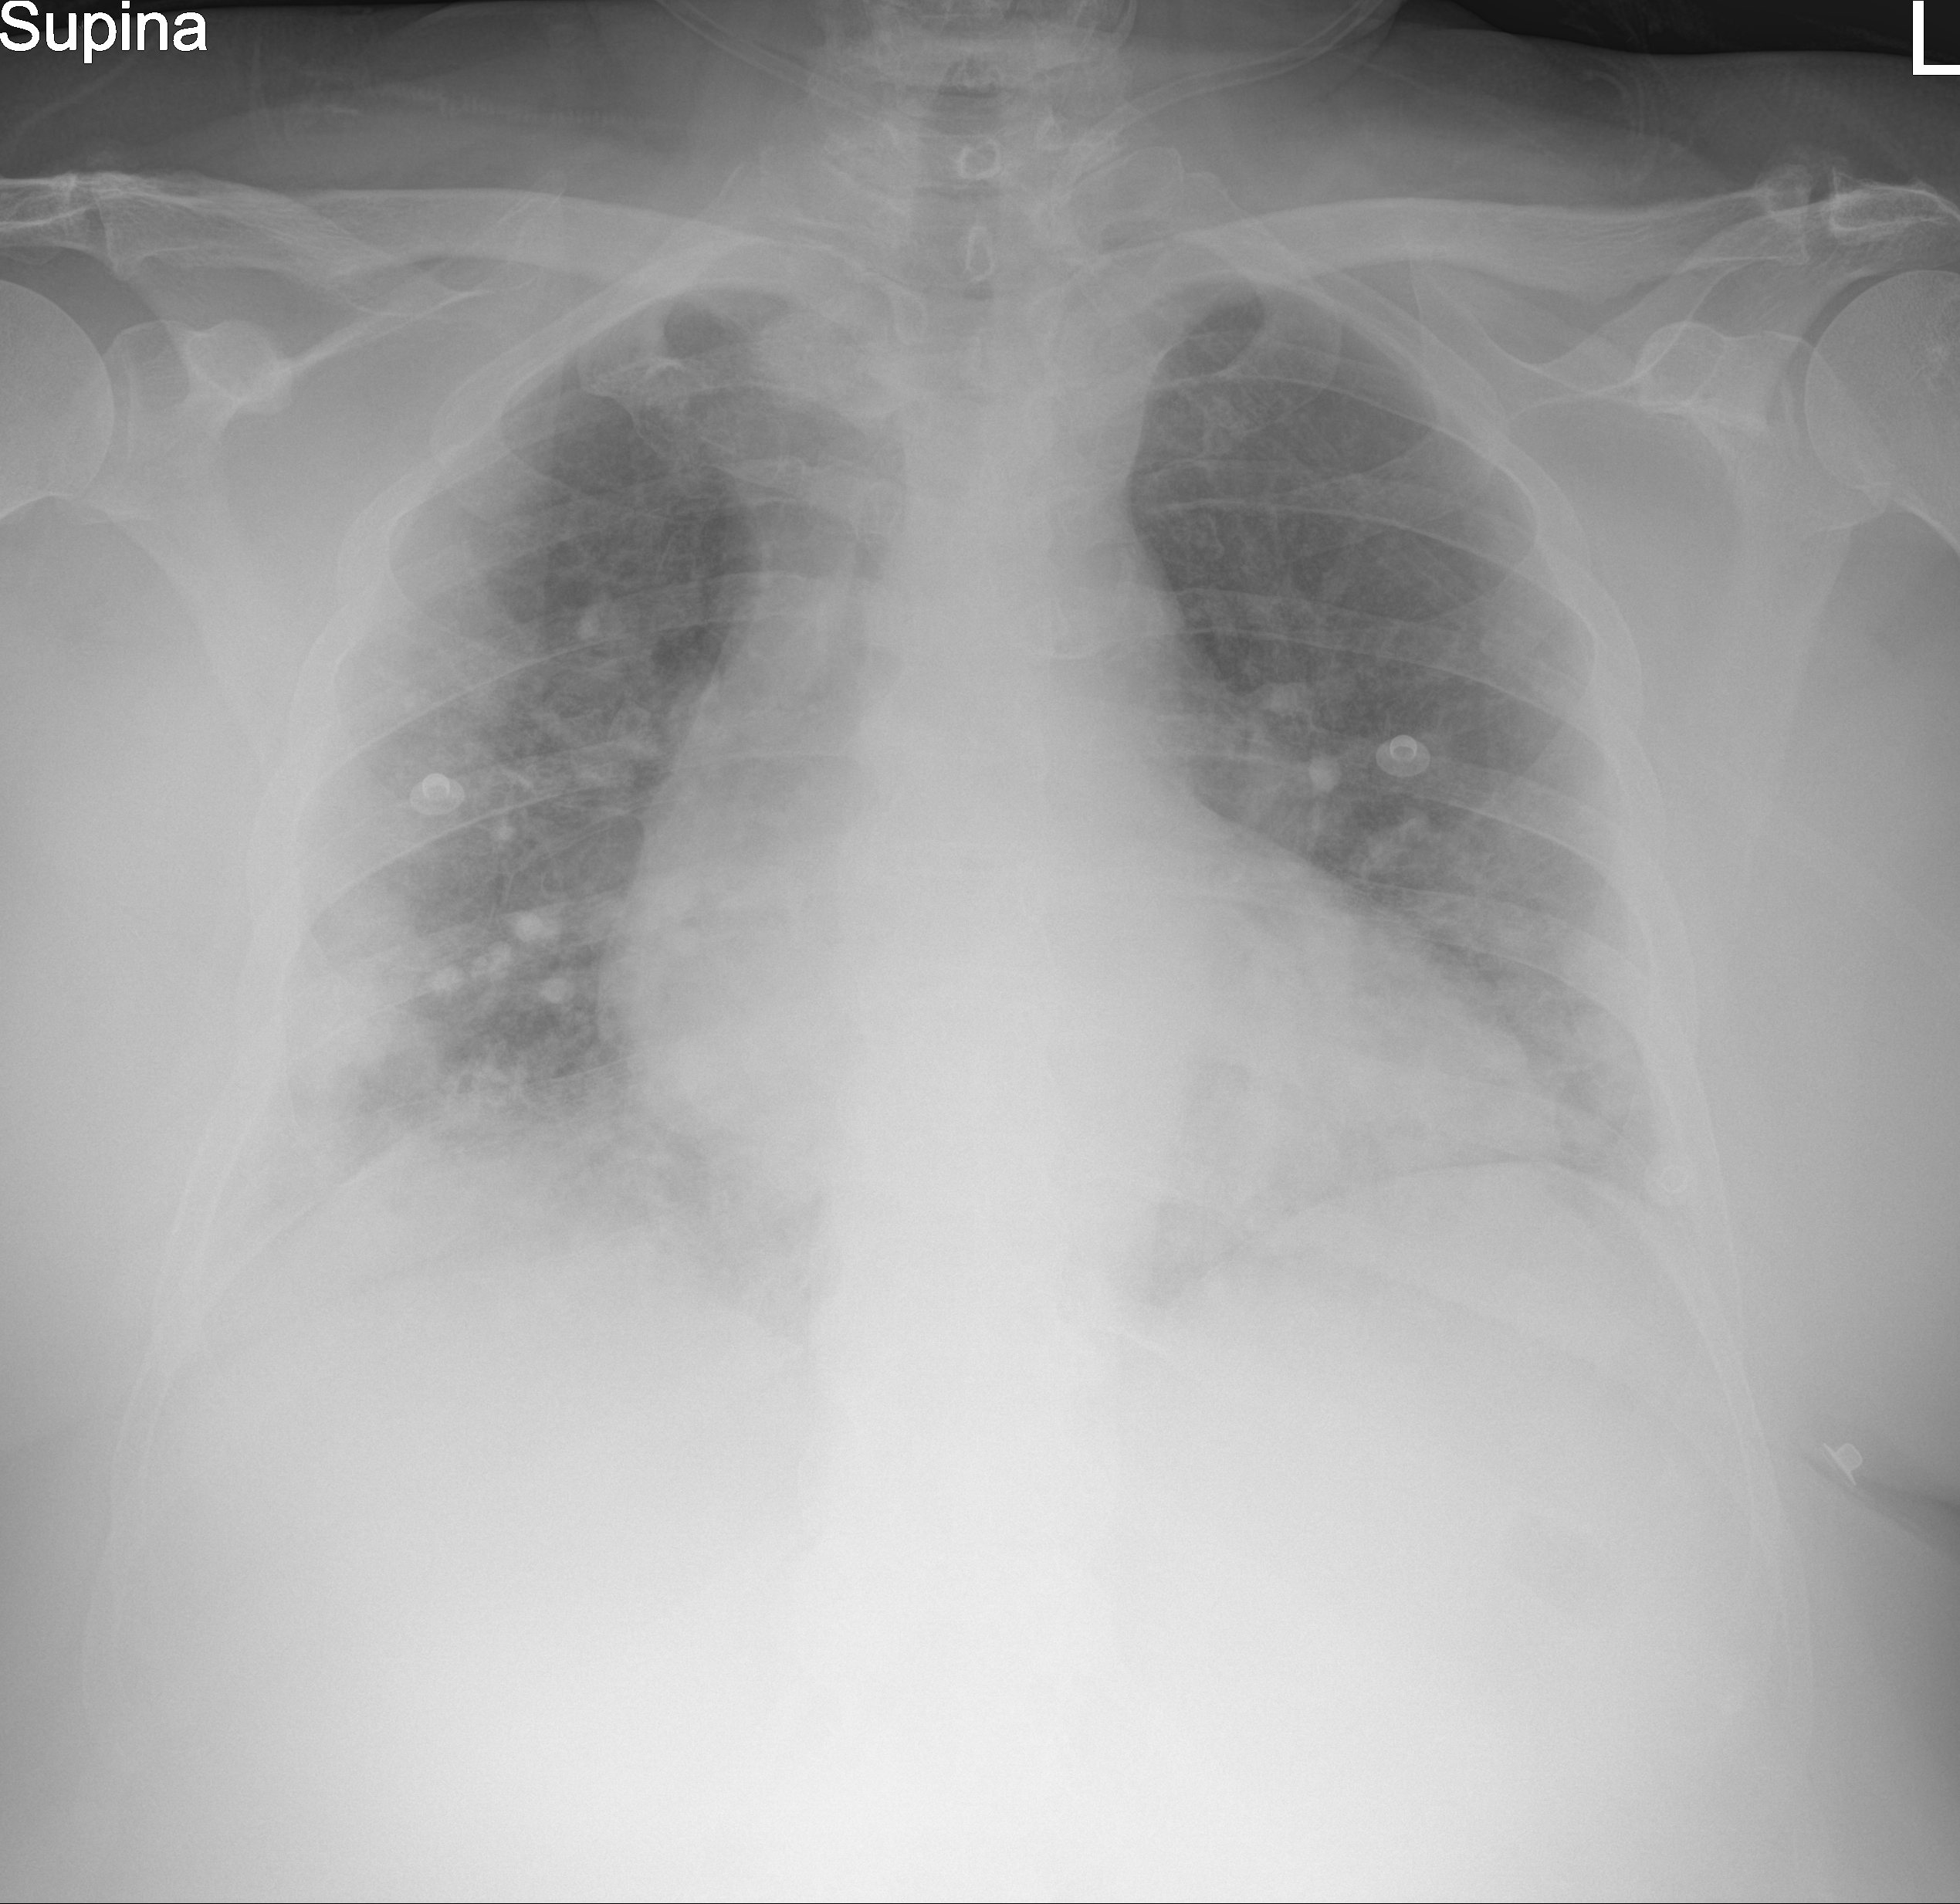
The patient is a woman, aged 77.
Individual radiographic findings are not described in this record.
Radiograph of the thorax, anteroposterior (AP) projection.
LABORATORY (SARS-CoV-2, nasopharyngeal swab):
Positive.